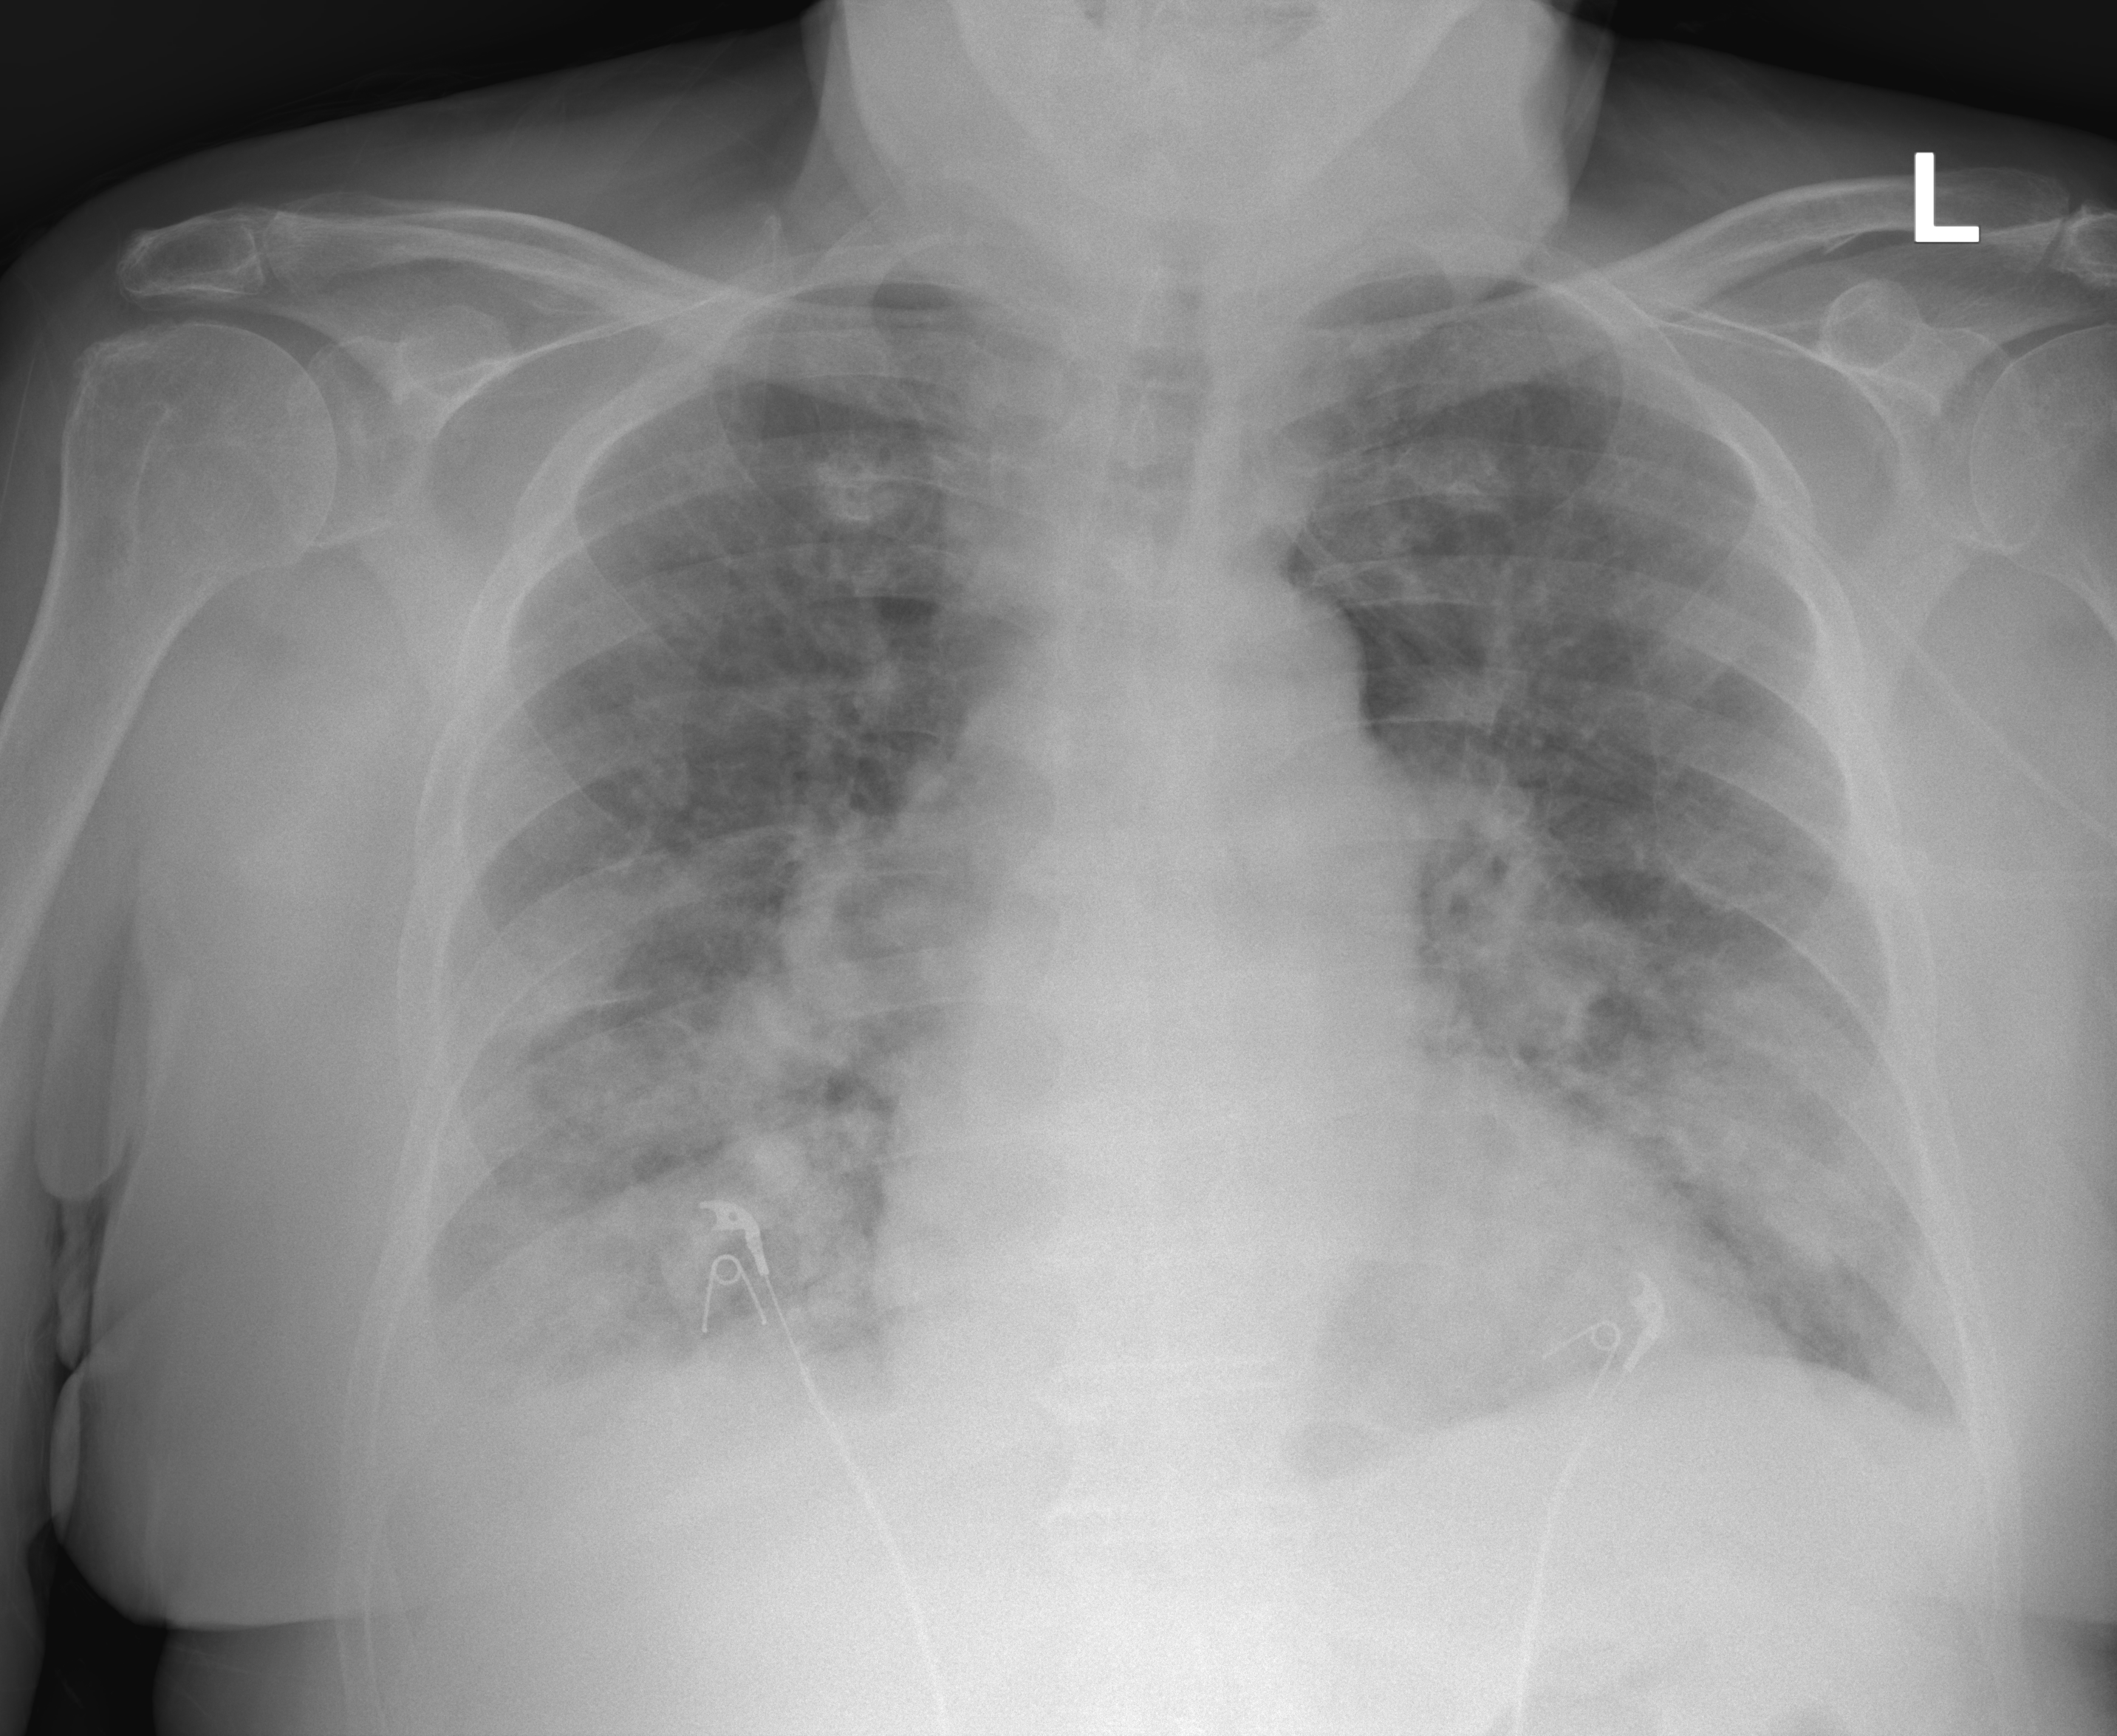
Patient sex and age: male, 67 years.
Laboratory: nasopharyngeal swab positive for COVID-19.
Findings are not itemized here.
This is a chest radiograph in the AP projection.
The examination was labelled abnormal.